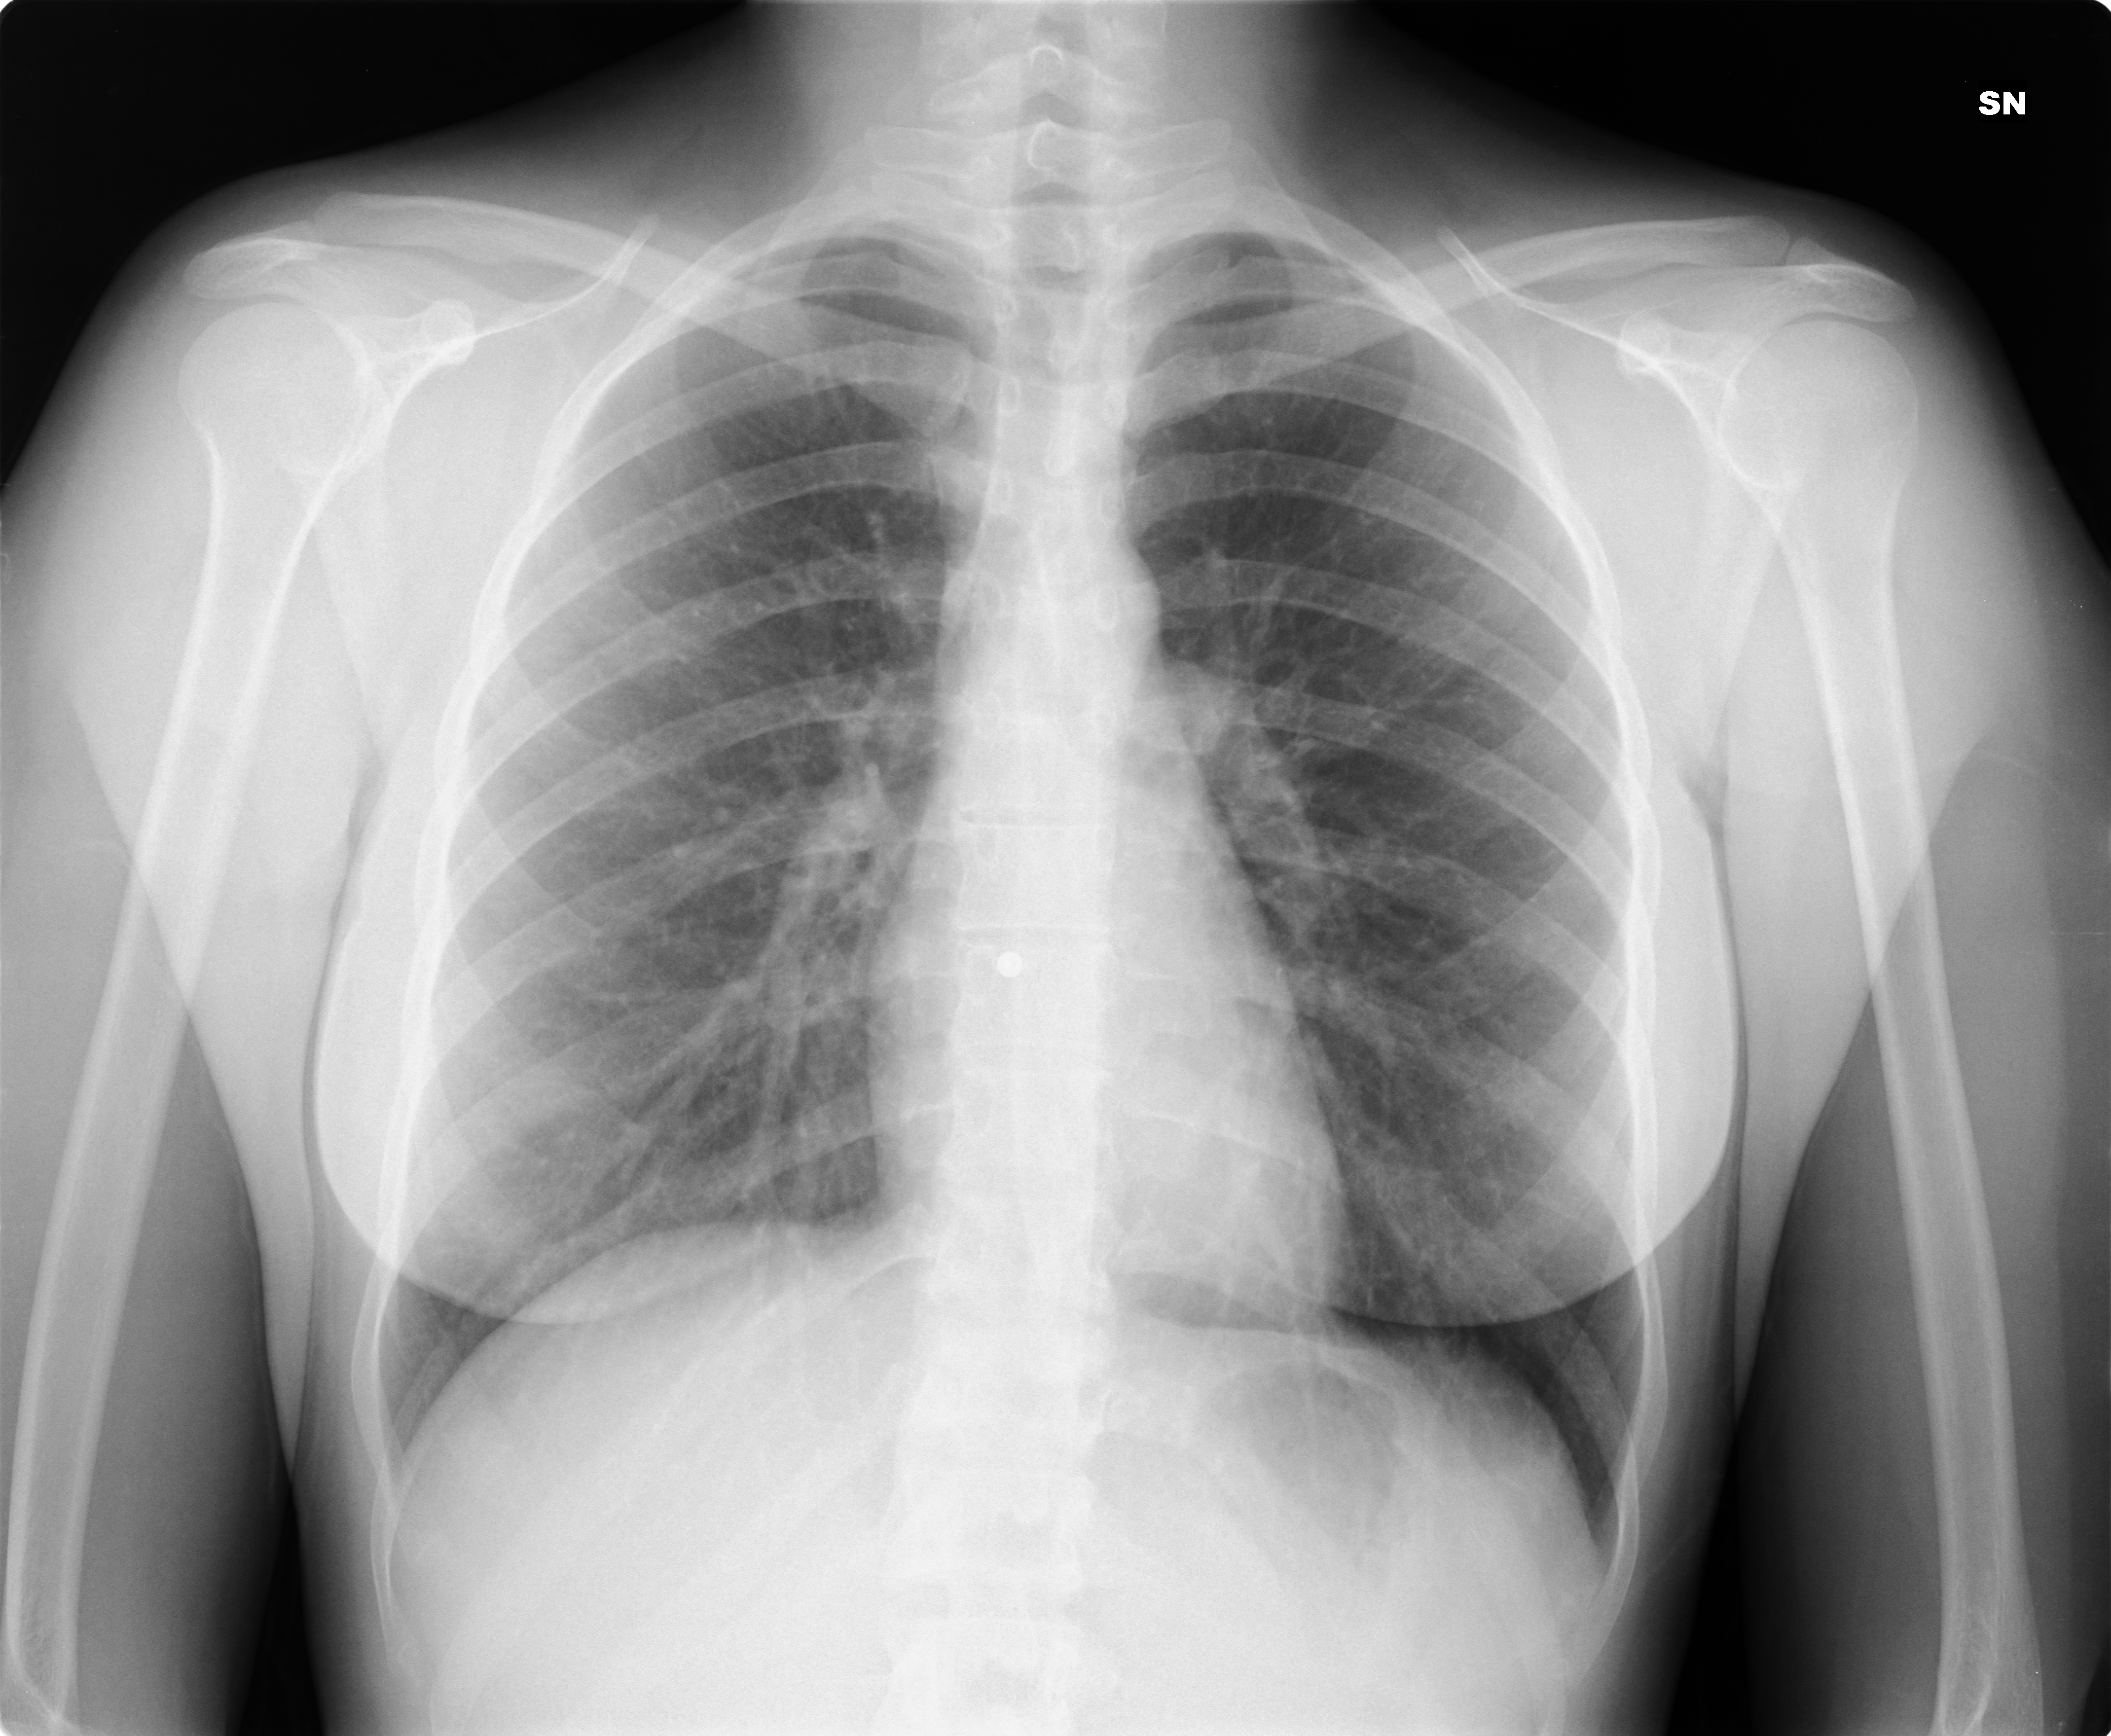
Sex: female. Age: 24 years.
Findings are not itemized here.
Chest X-ray (CXR).
A nasopharyngeal swab did not detect SARS-CoV-2 in this patient.
The radiologists saw no apparent lung abnormality.